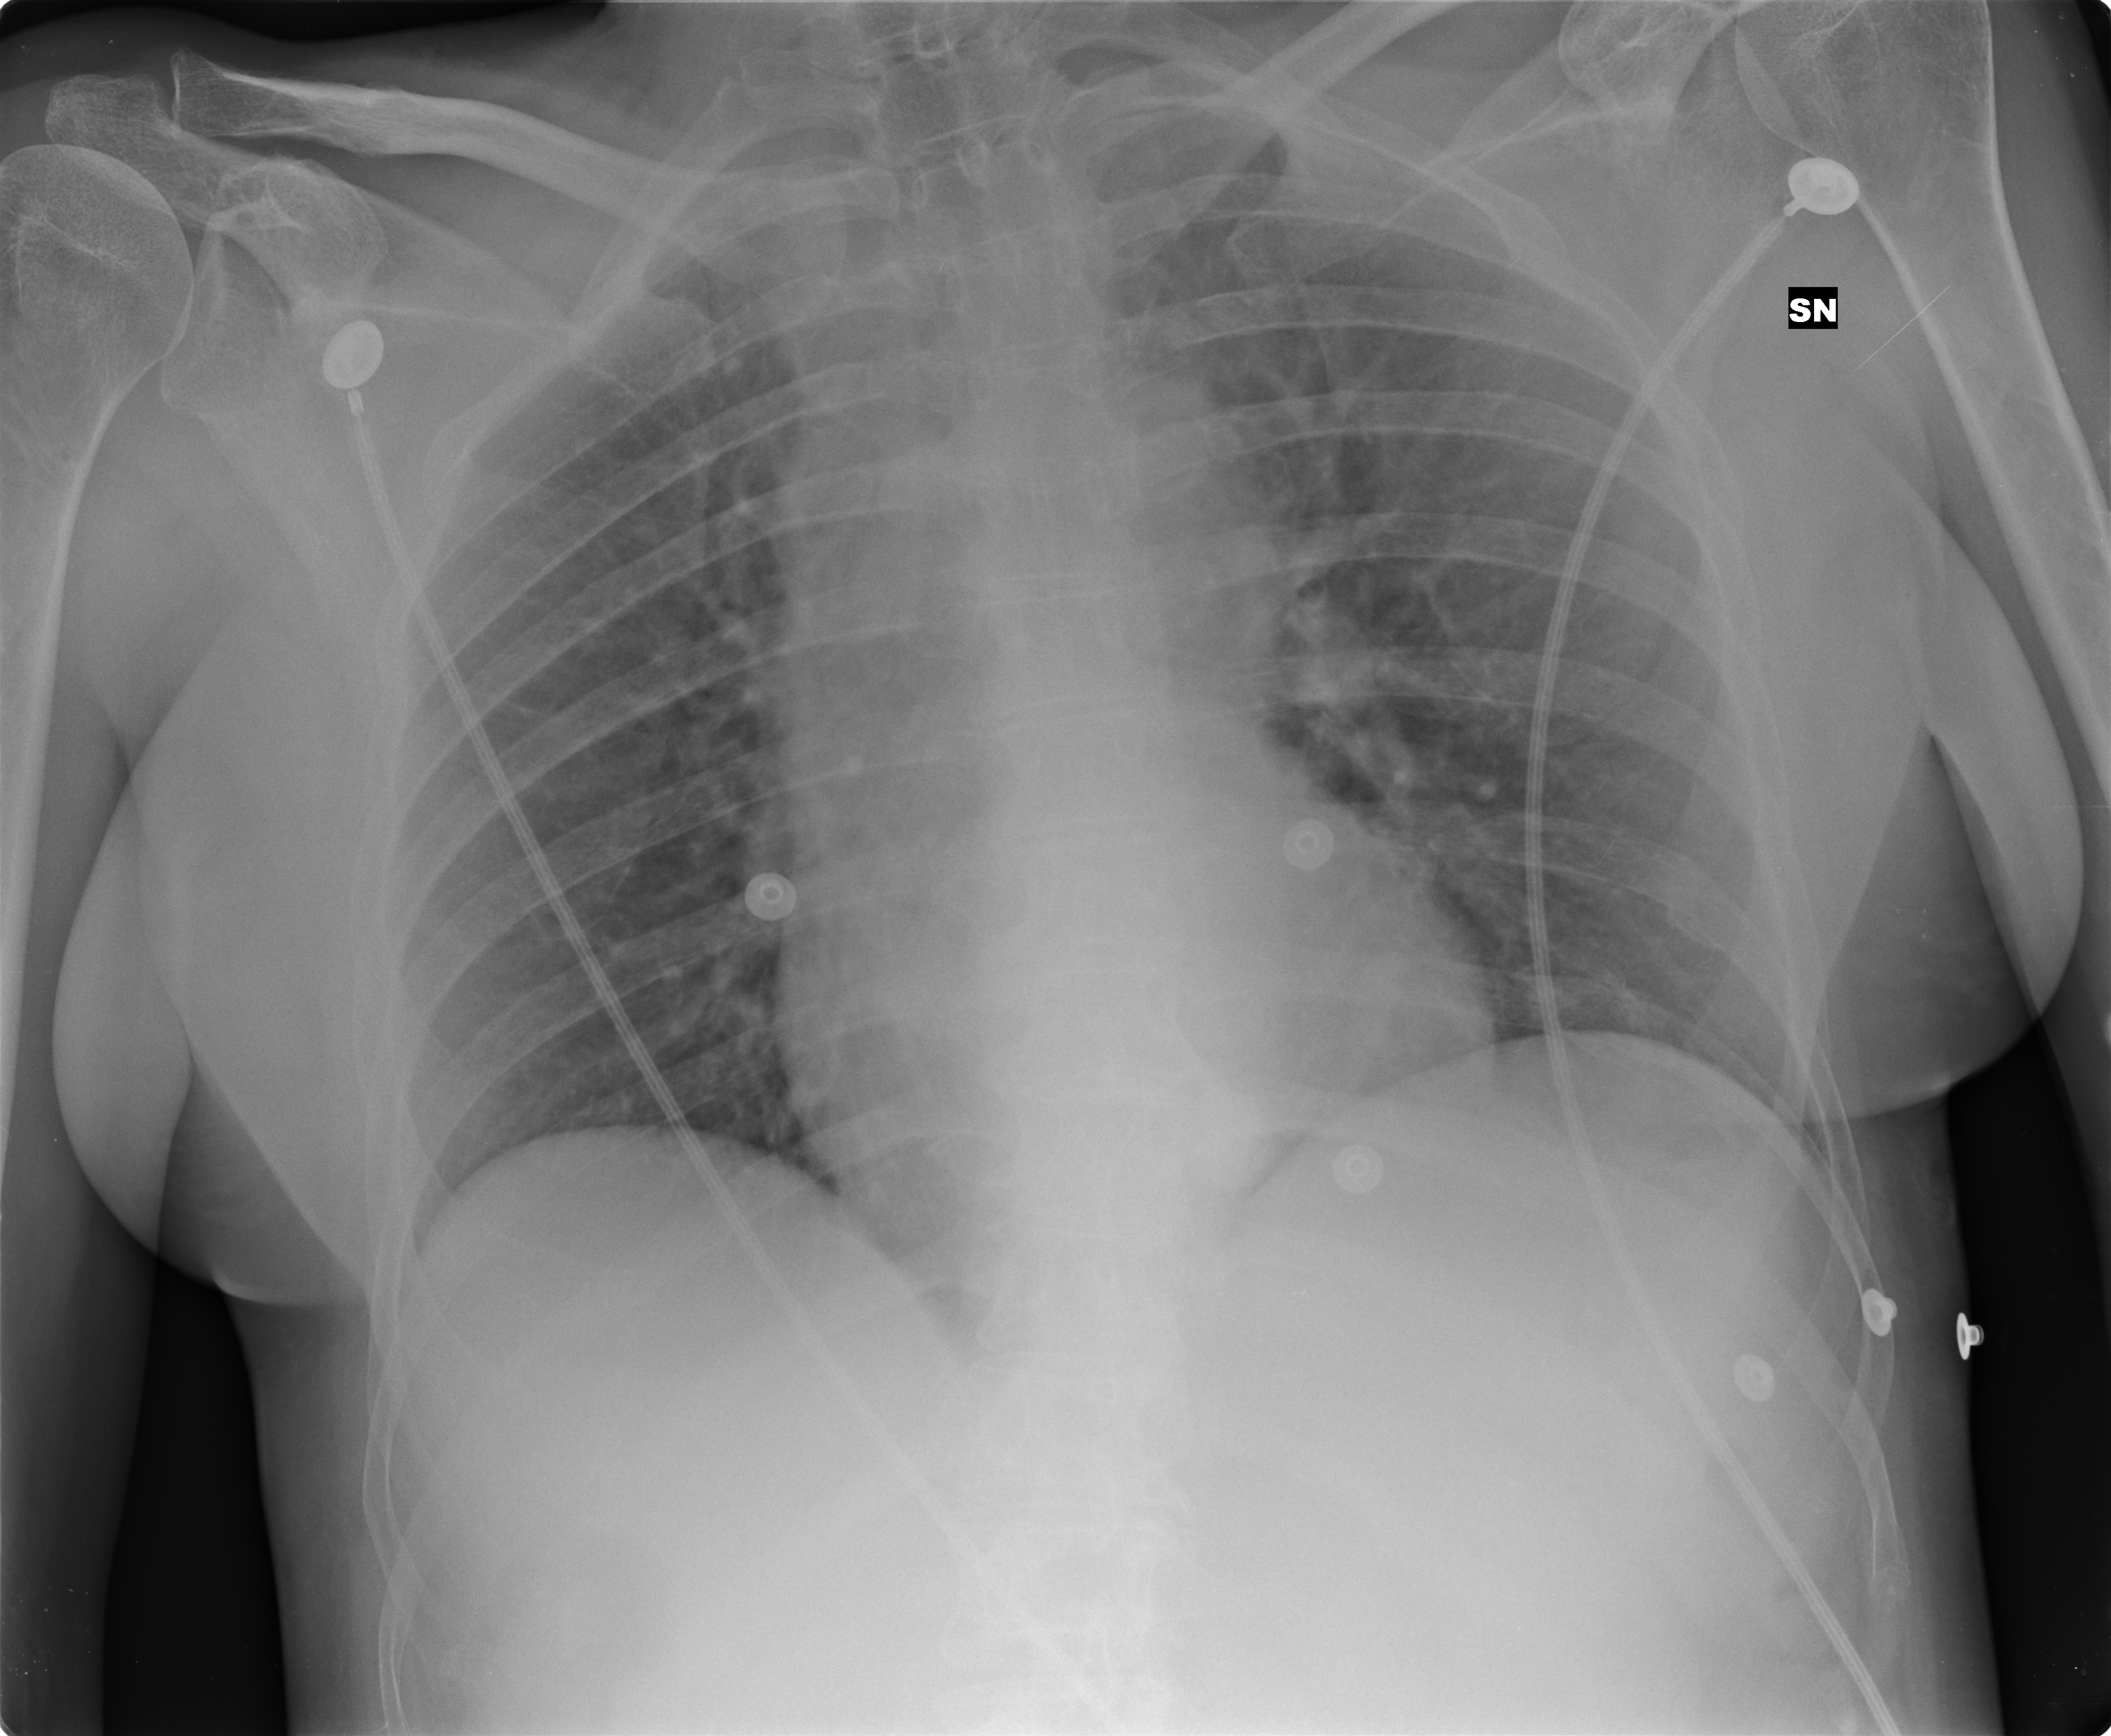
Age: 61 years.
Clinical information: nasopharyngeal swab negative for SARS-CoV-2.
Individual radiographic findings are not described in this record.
Examination: CXR
Sex: female
Radiologist review: no apparent lung abnormality